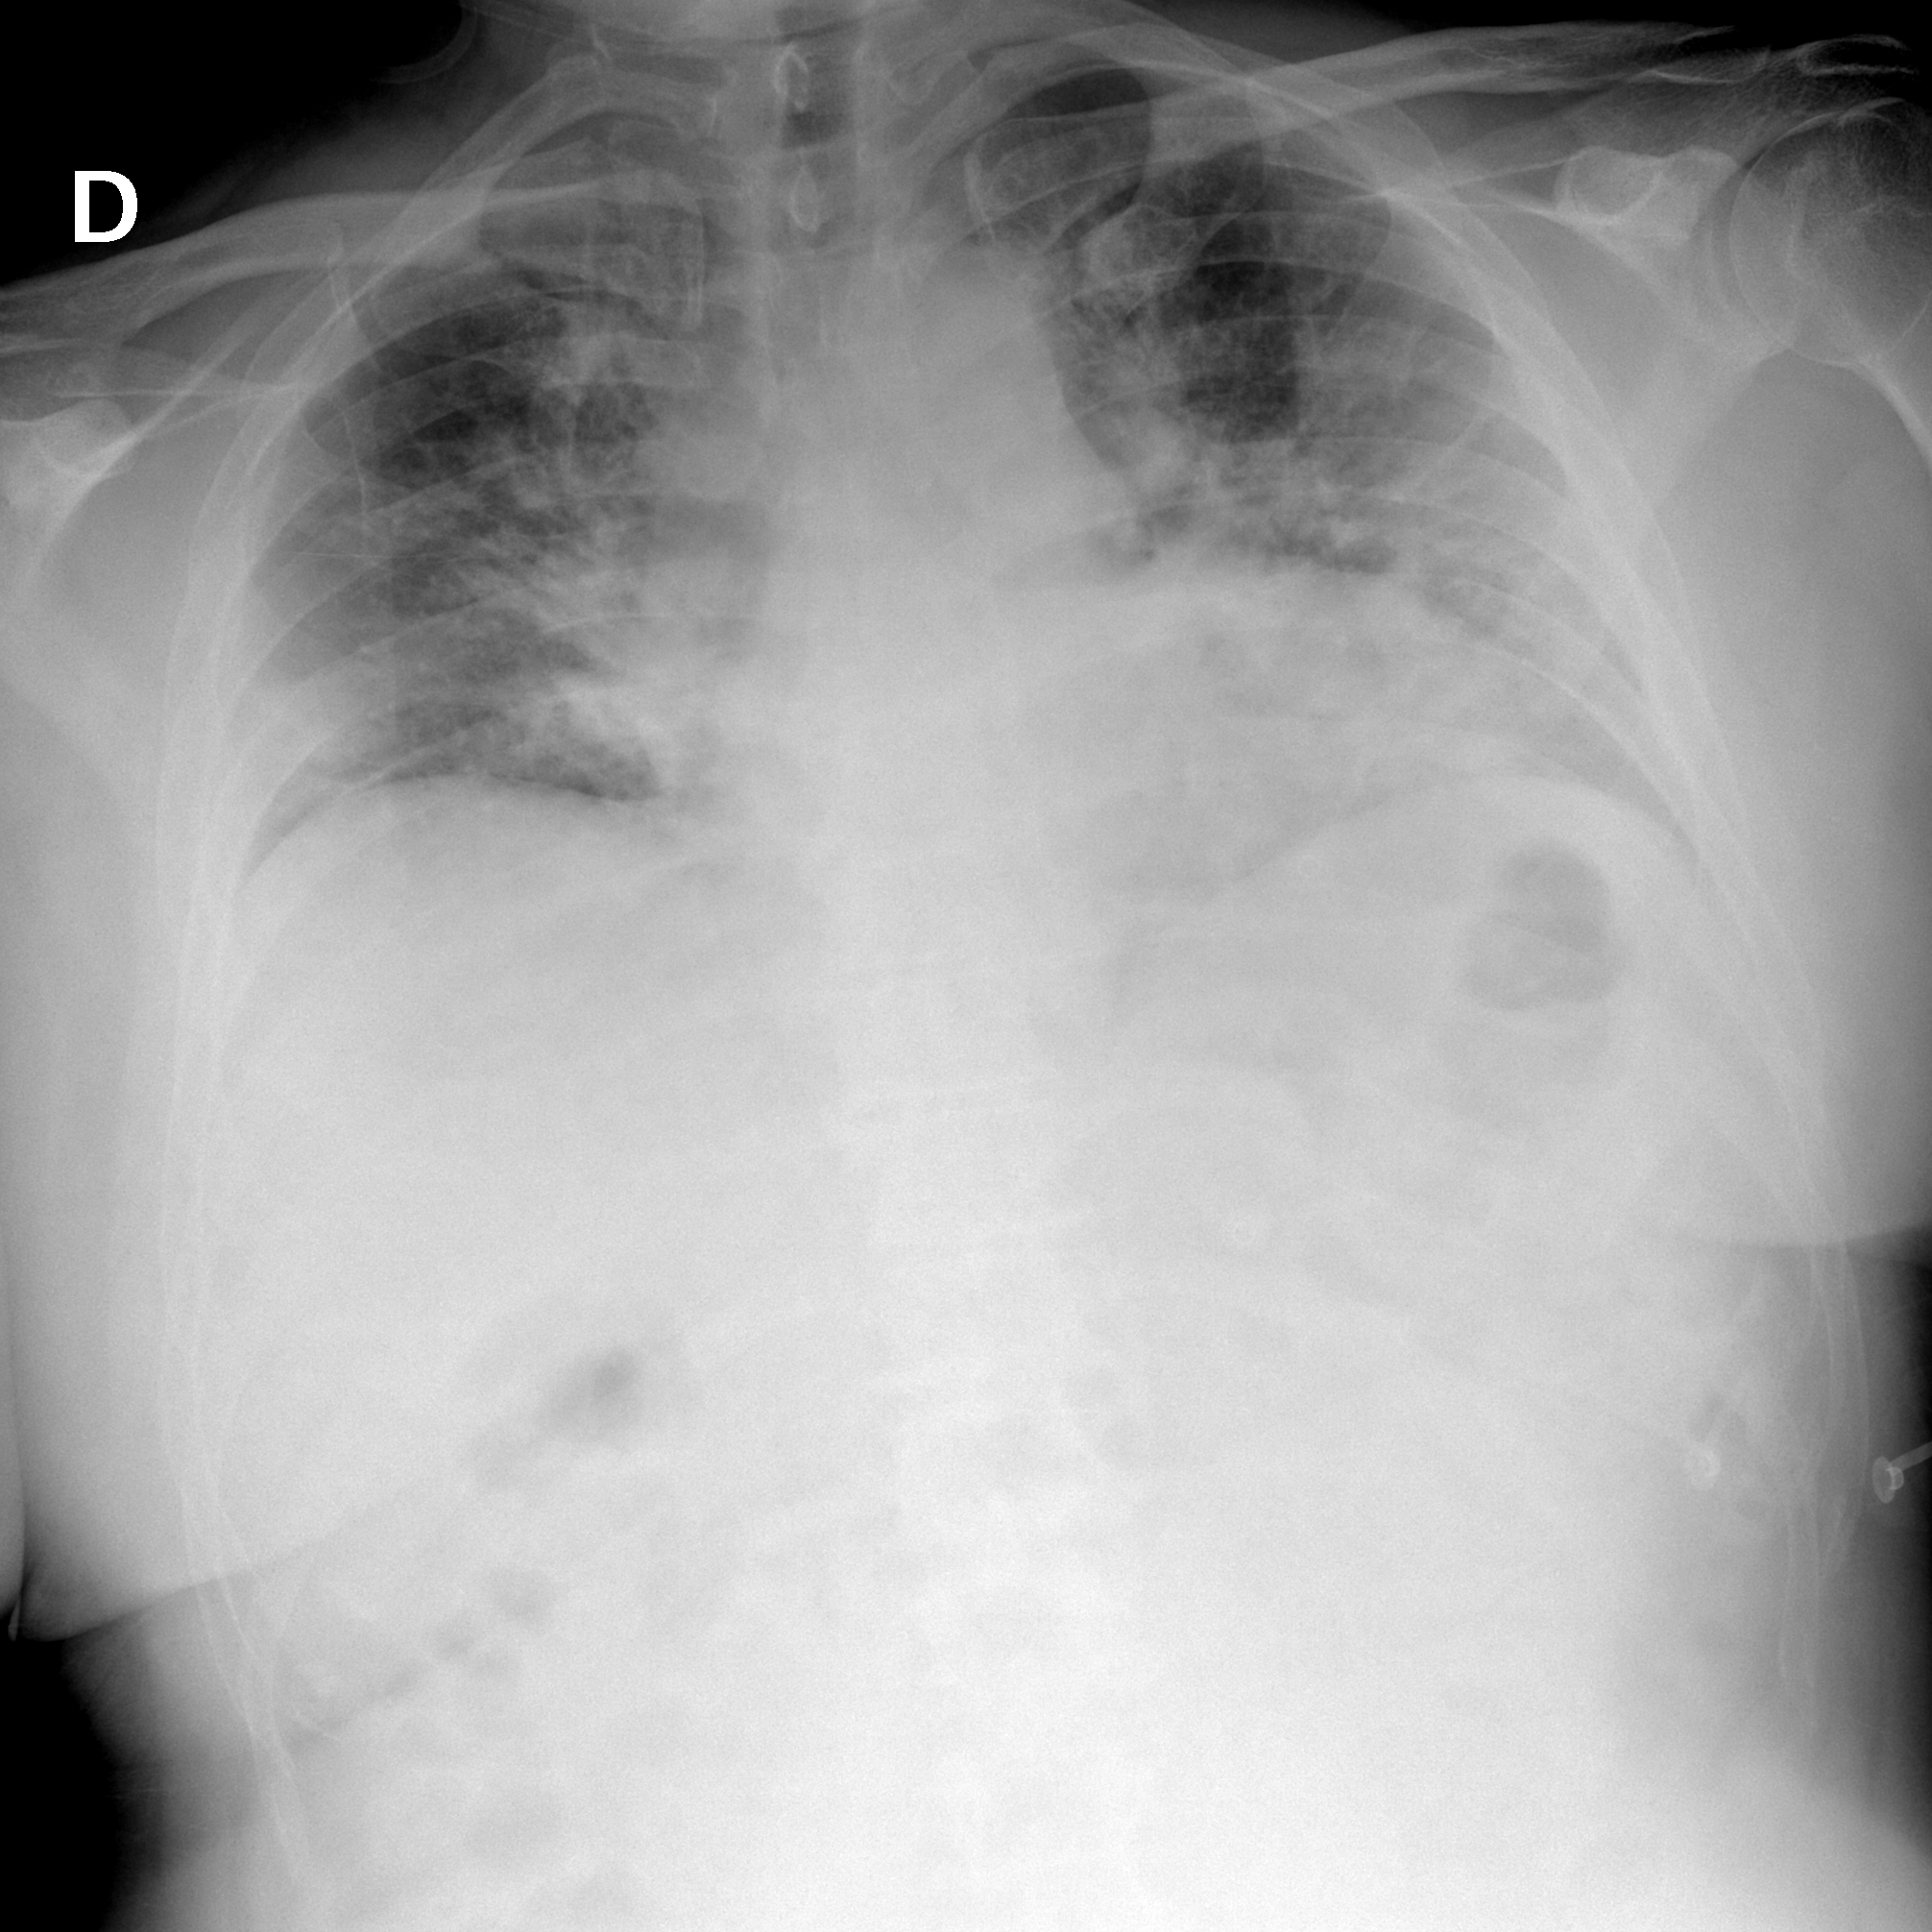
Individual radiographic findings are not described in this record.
Chest X-ray, AP (anteroposterior) projection.
COVID-19 swab result:
Positive (virus detected).